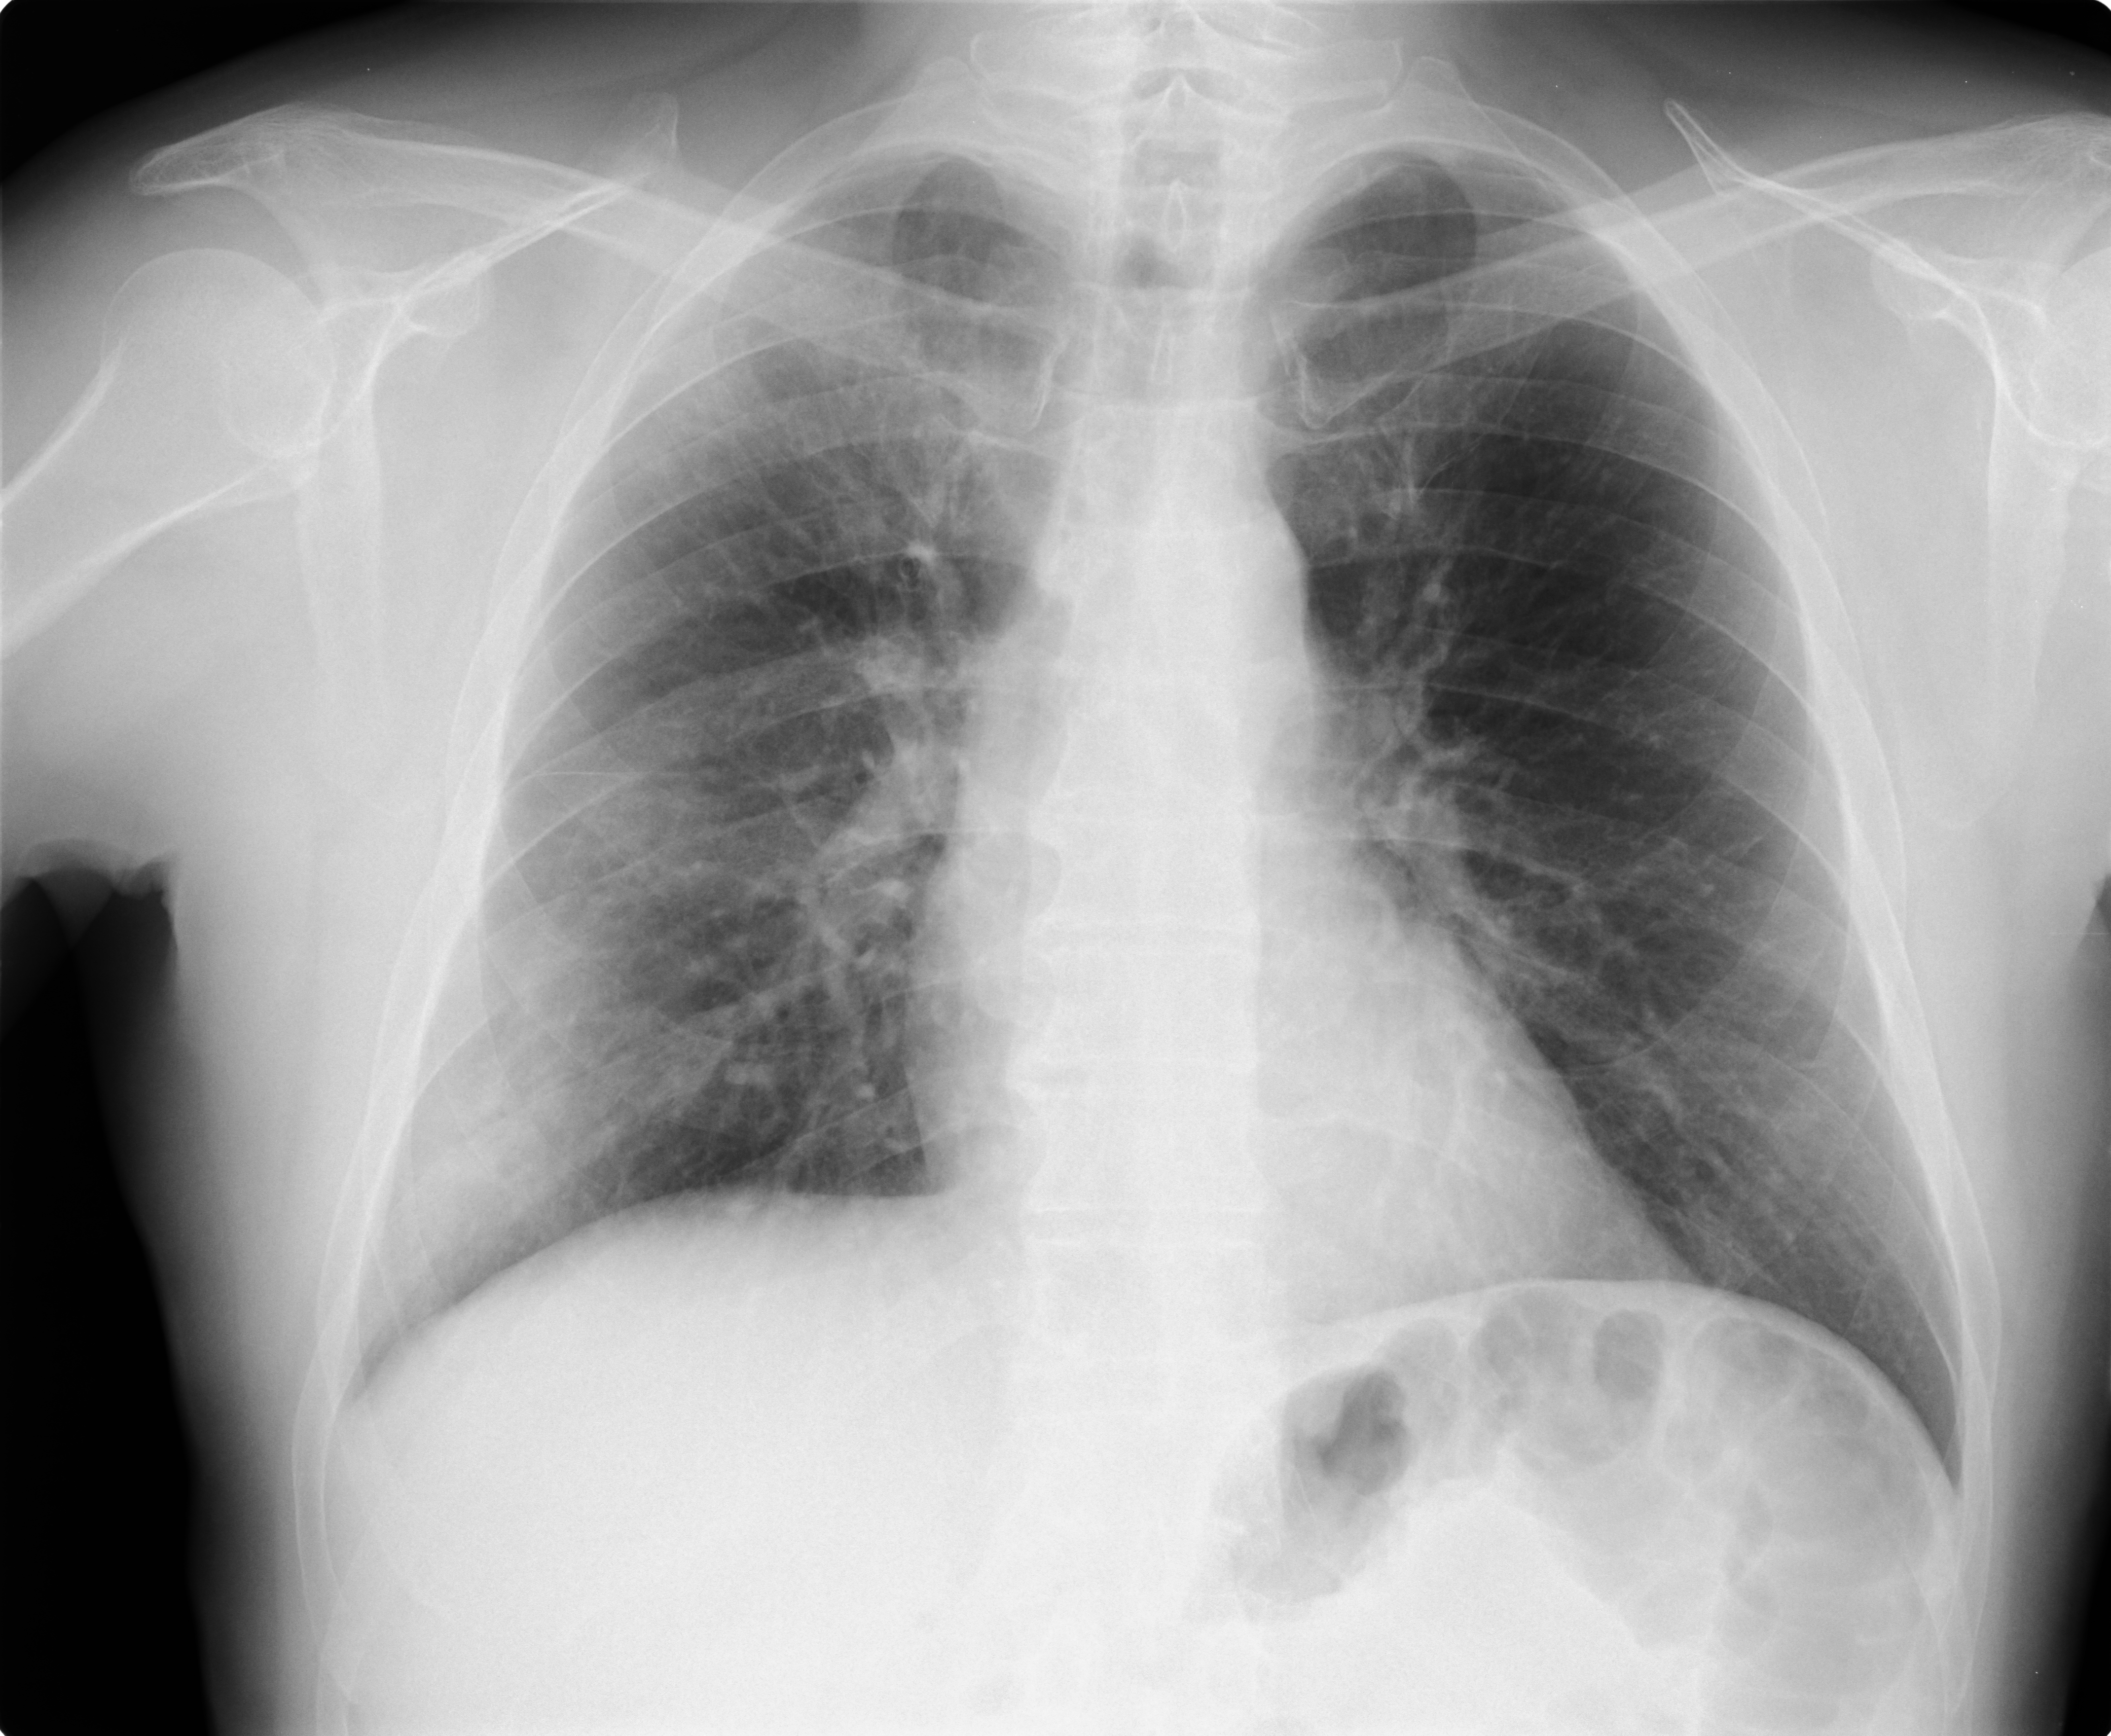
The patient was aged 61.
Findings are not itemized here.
Study: chest radiograph
Patient sex: male
SARS-CoV-2 swab result: positive (virus detected)
Radiologists' label: abnormal finding present